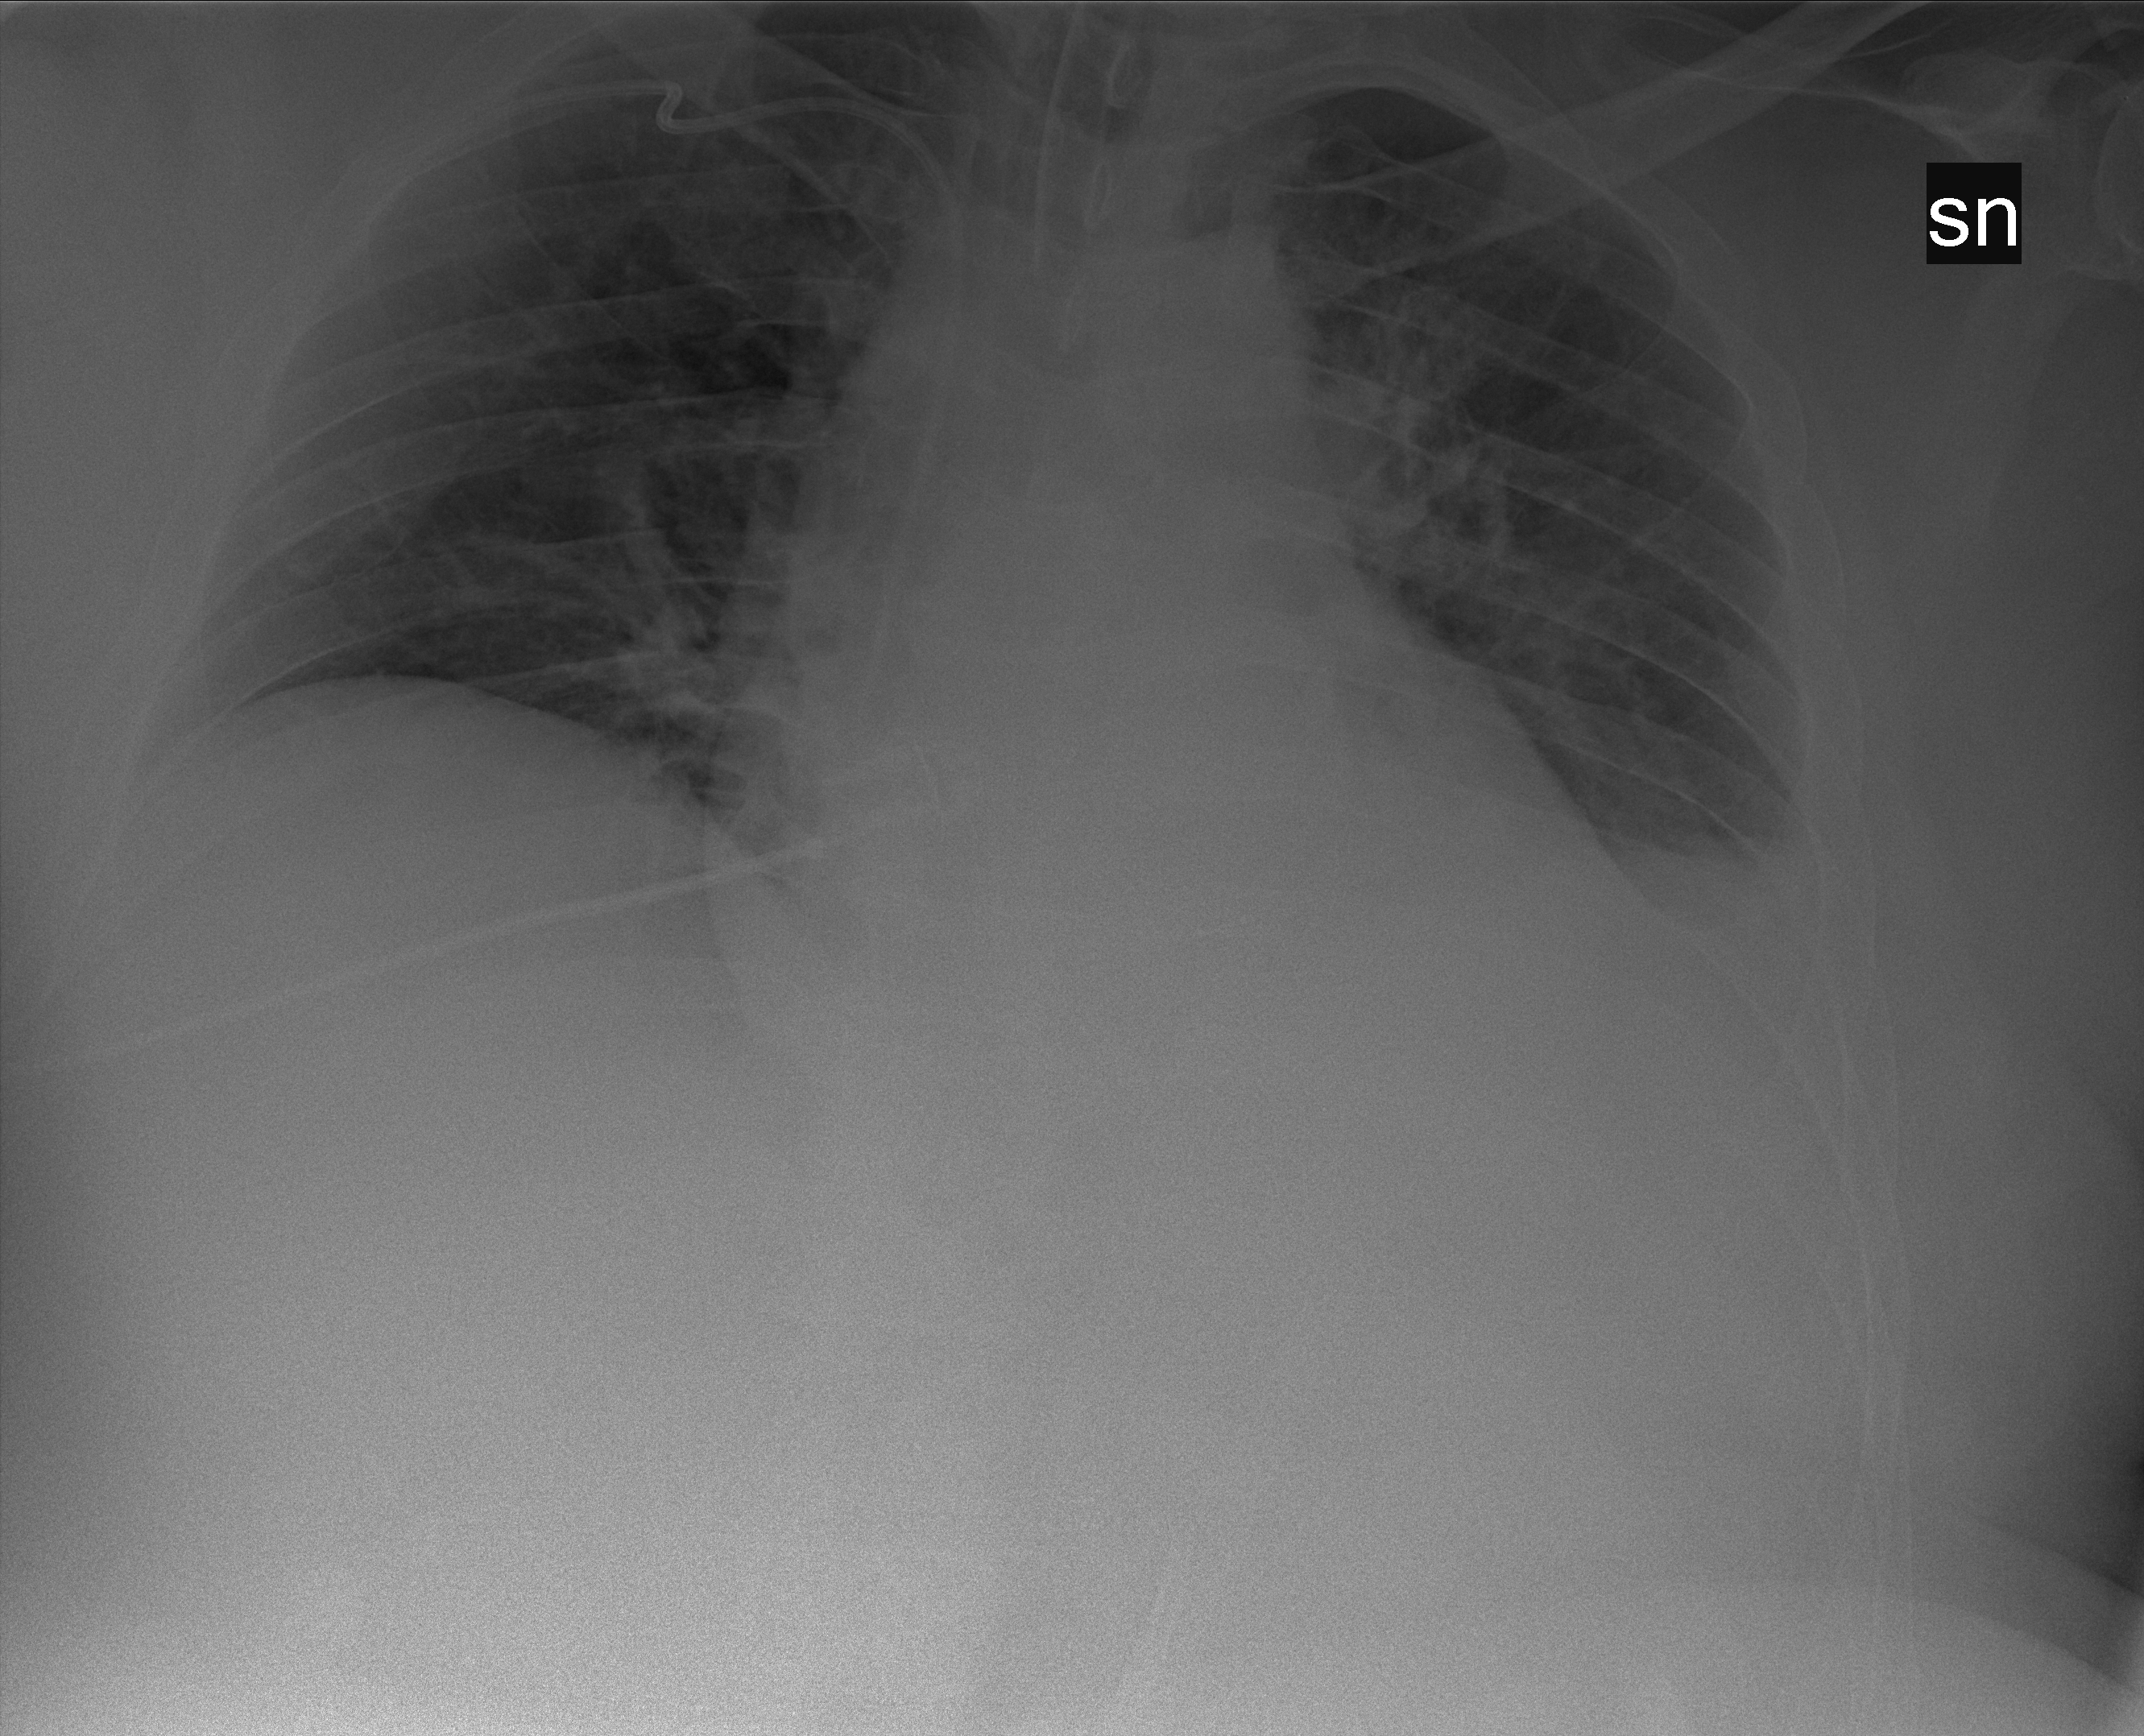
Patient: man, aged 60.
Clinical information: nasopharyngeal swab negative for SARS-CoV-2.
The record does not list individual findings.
Radiograph of the thorax.
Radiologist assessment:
Abnormal (finding recorded).